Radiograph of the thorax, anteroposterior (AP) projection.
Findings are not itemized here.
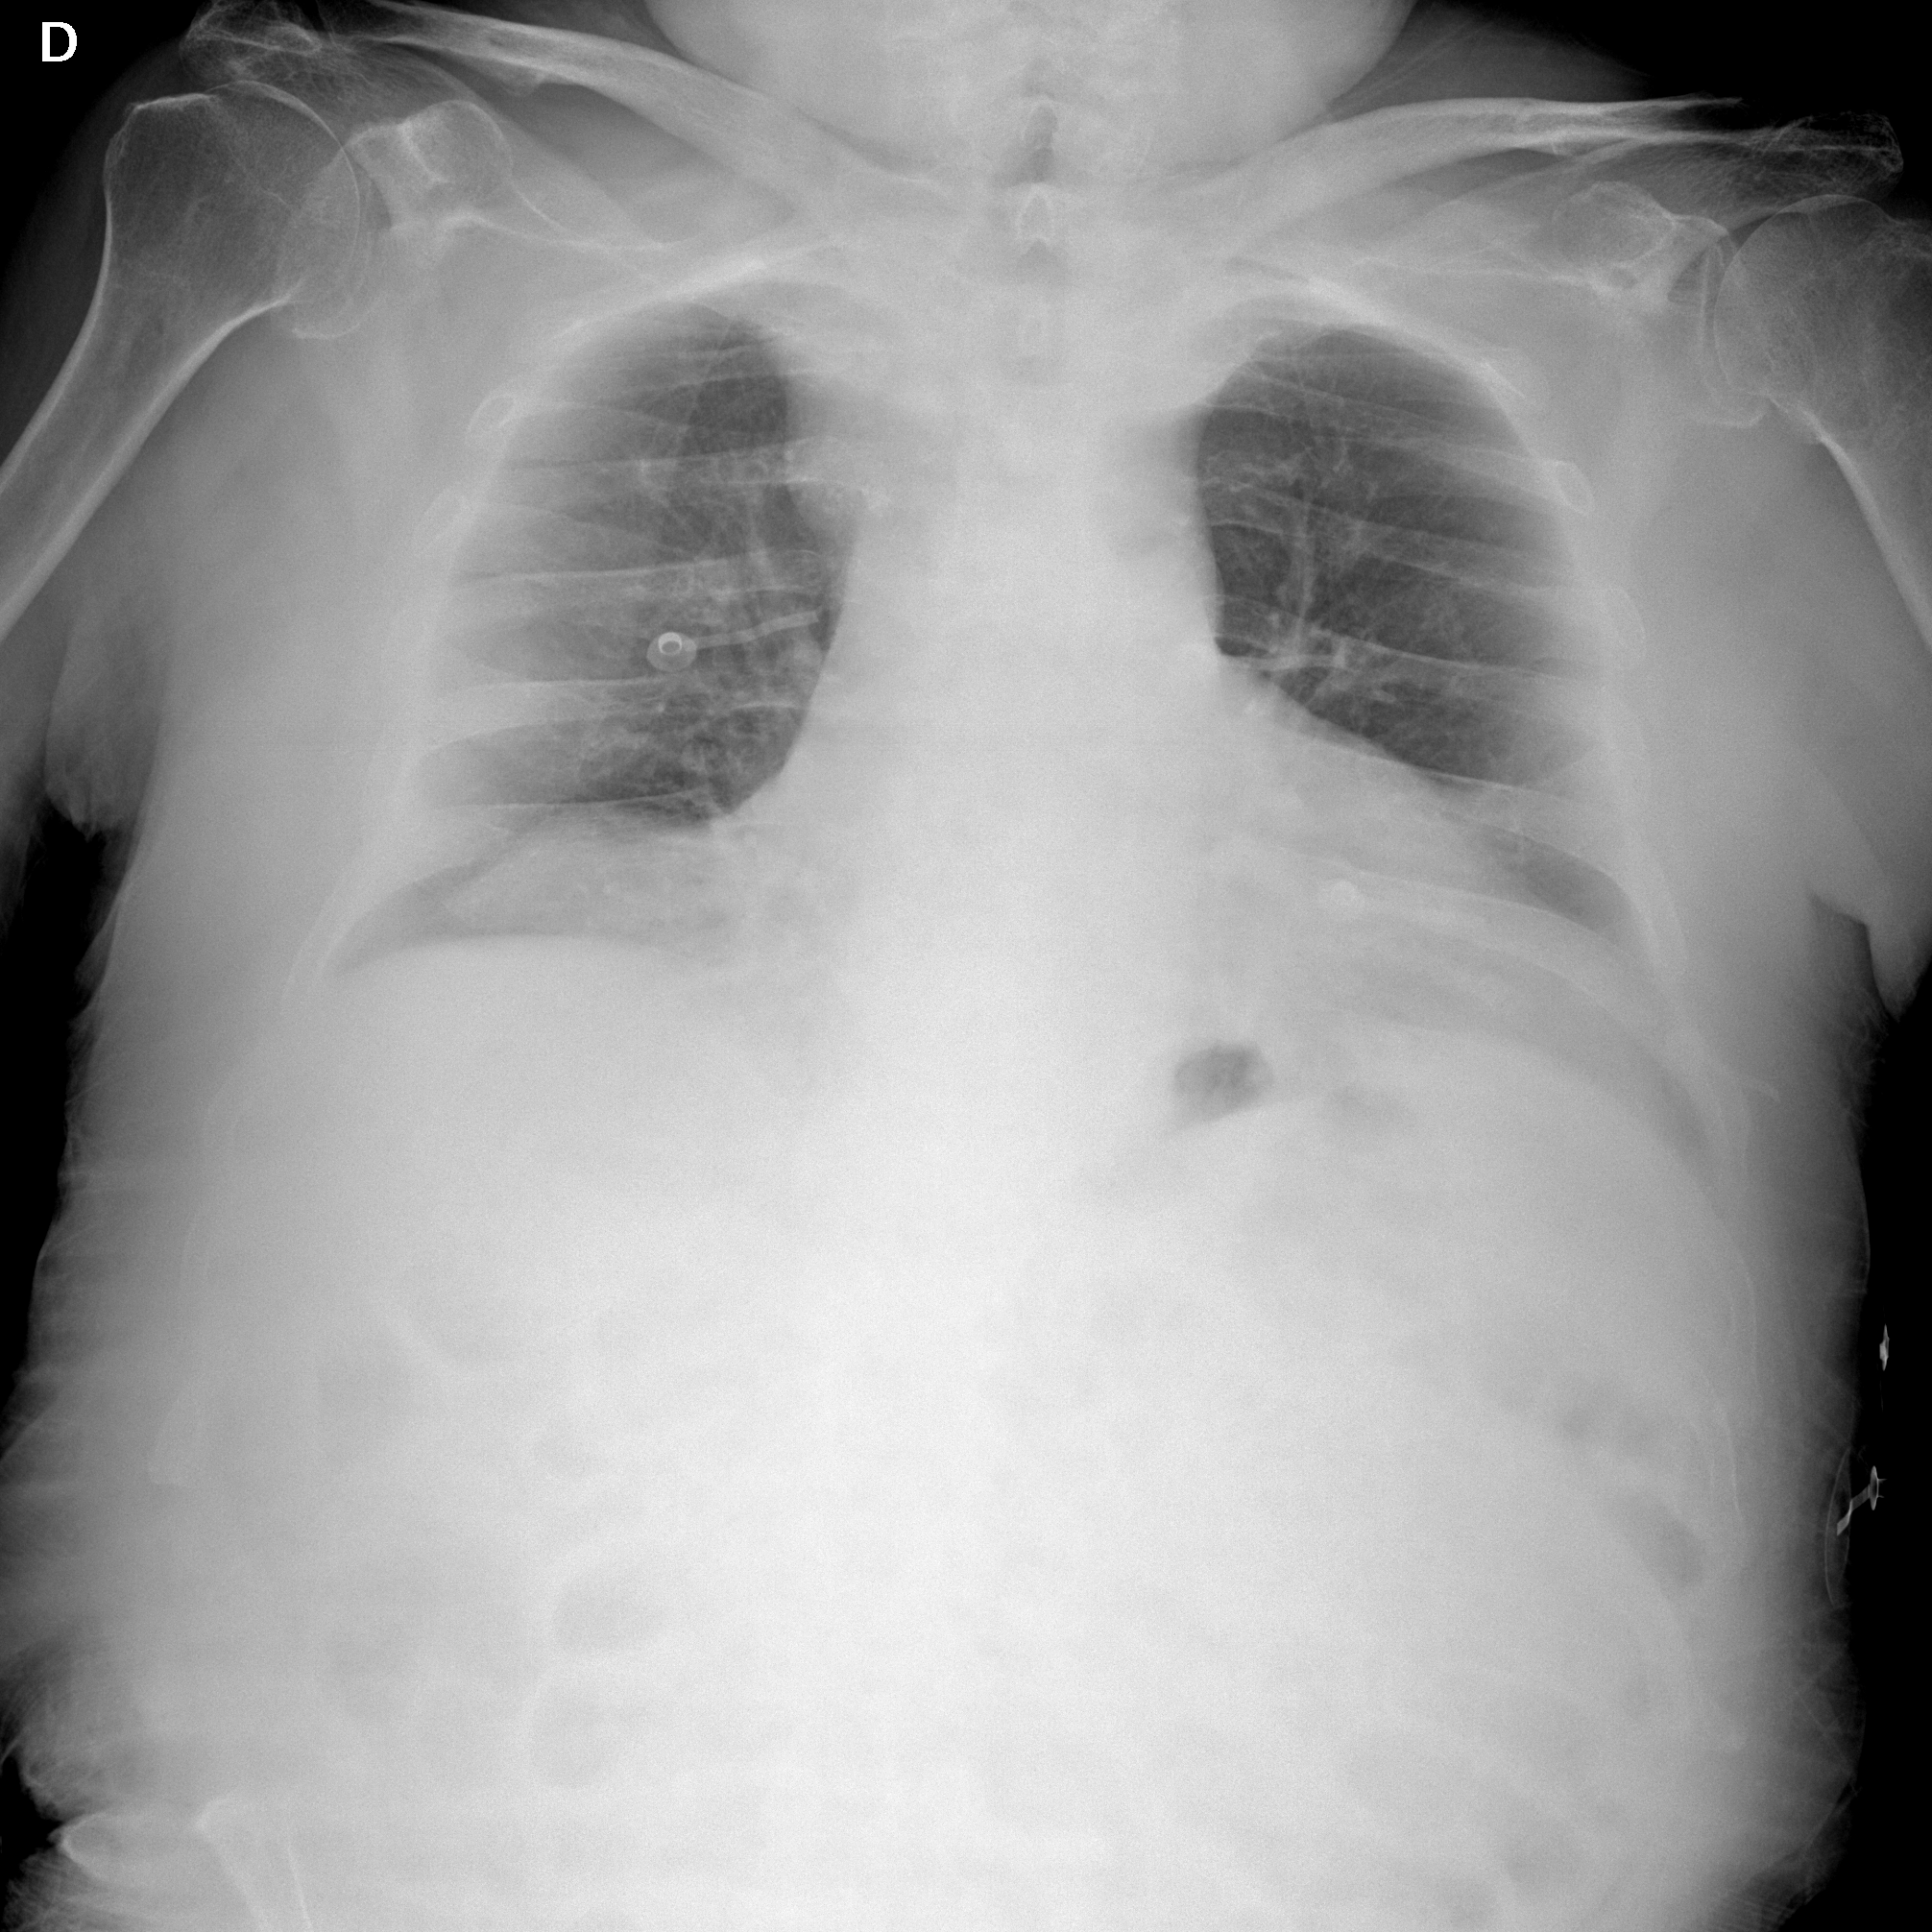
{
  "sars_cov_2_swab": "negative",
  "finding_label": "no apparent lung pathology"
}